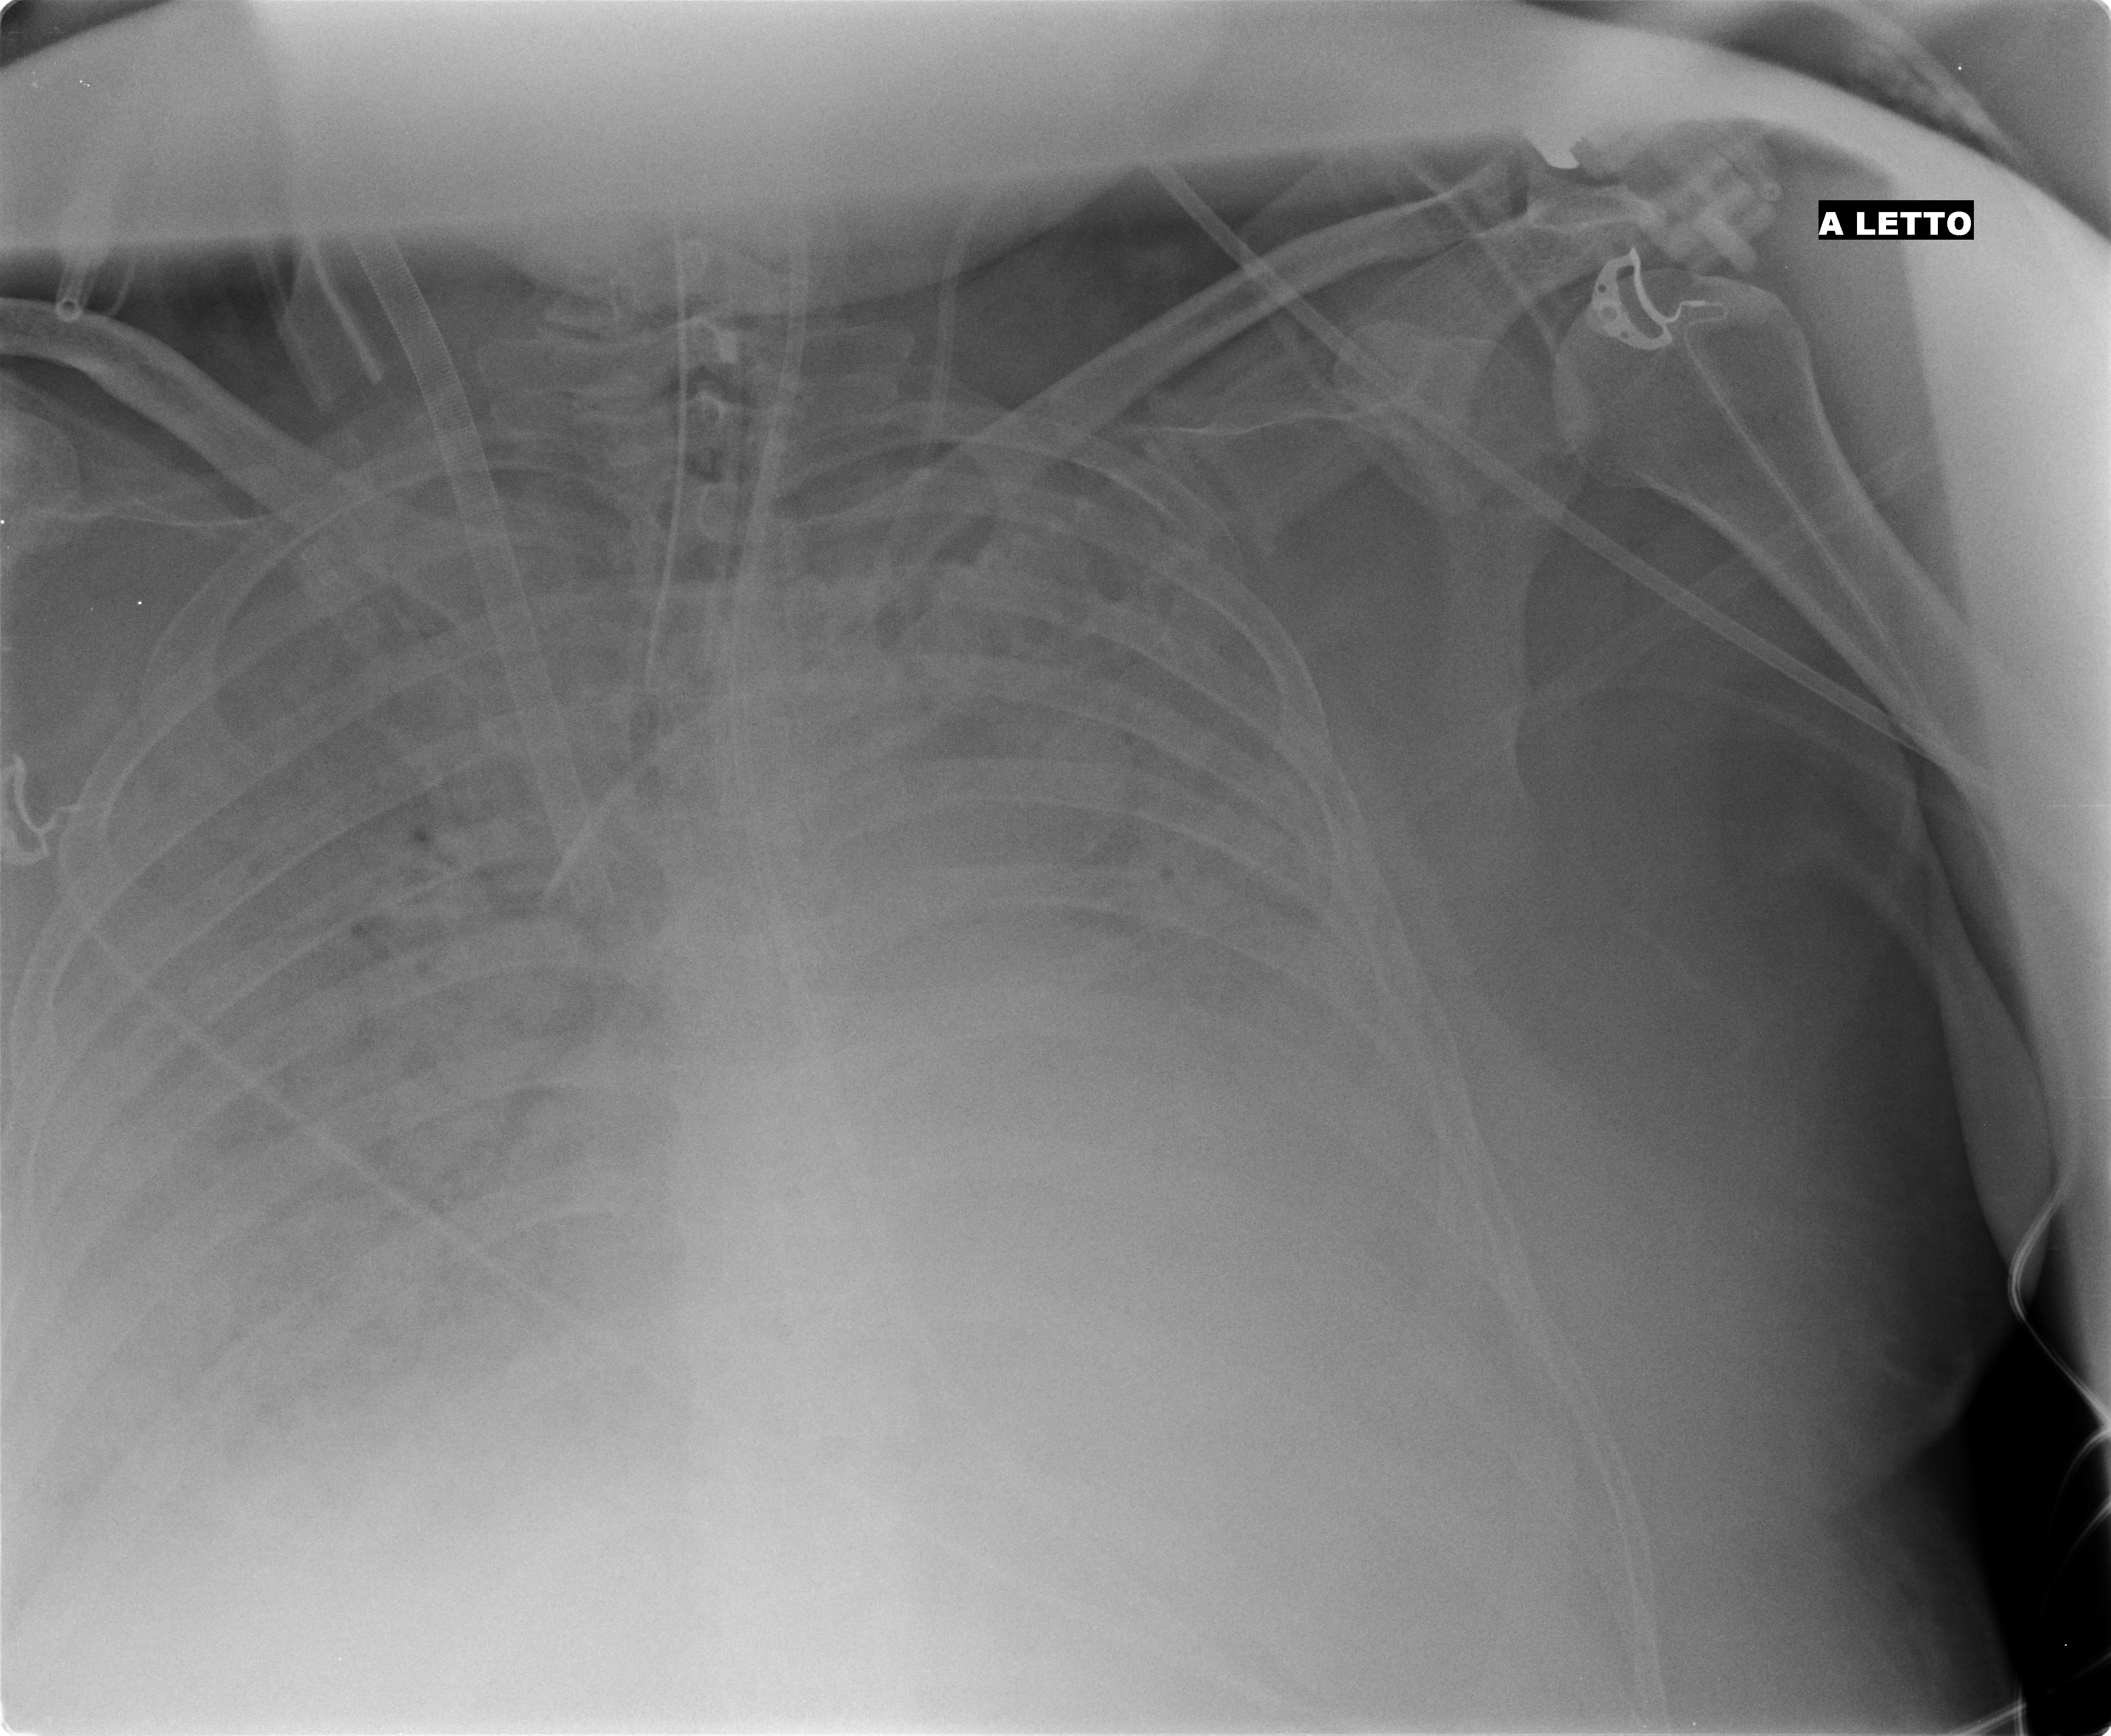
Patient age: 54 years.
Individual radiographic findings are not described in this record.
This is a radiograph of the chest.
The patient tested positive for COVID-19 on a nasopharyngeal swab.
The examination was labelled abnormal by radiologists.